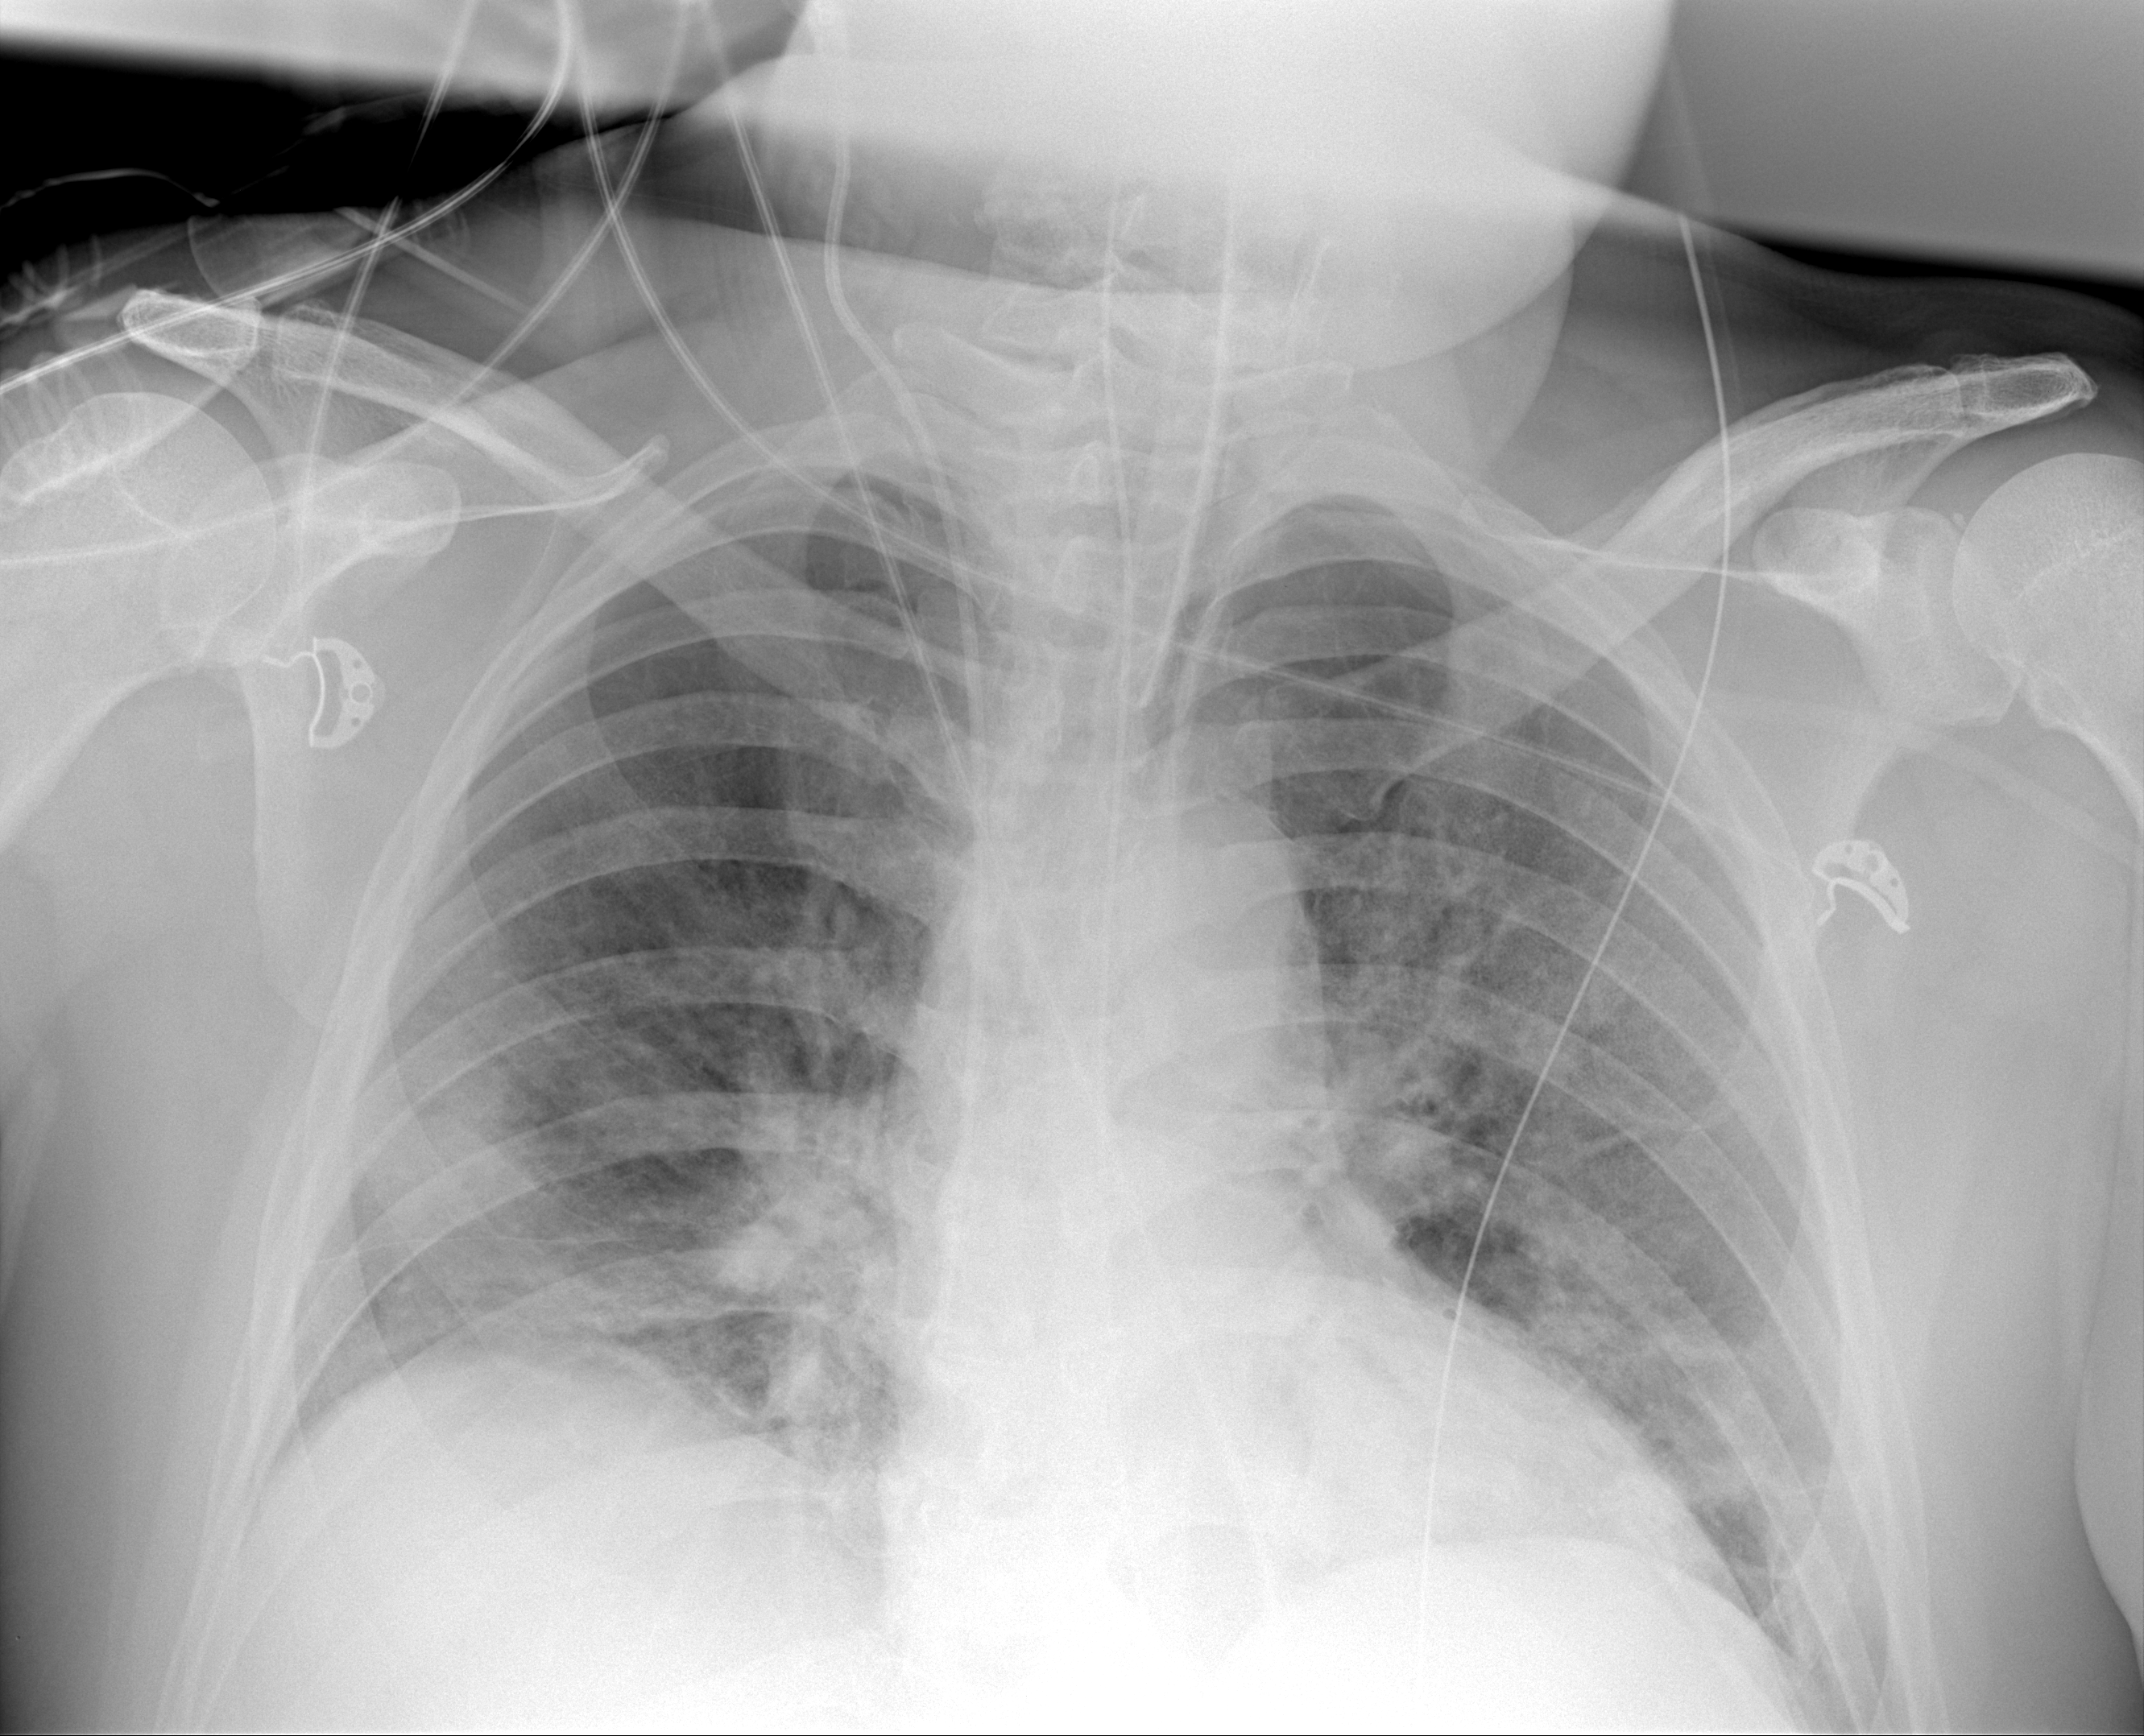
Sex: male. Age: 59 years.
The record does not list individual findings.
CXR, AP (anteroposterior).
COVID-19 swab result:
Positive.
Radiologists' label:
Radiological finding recorded.